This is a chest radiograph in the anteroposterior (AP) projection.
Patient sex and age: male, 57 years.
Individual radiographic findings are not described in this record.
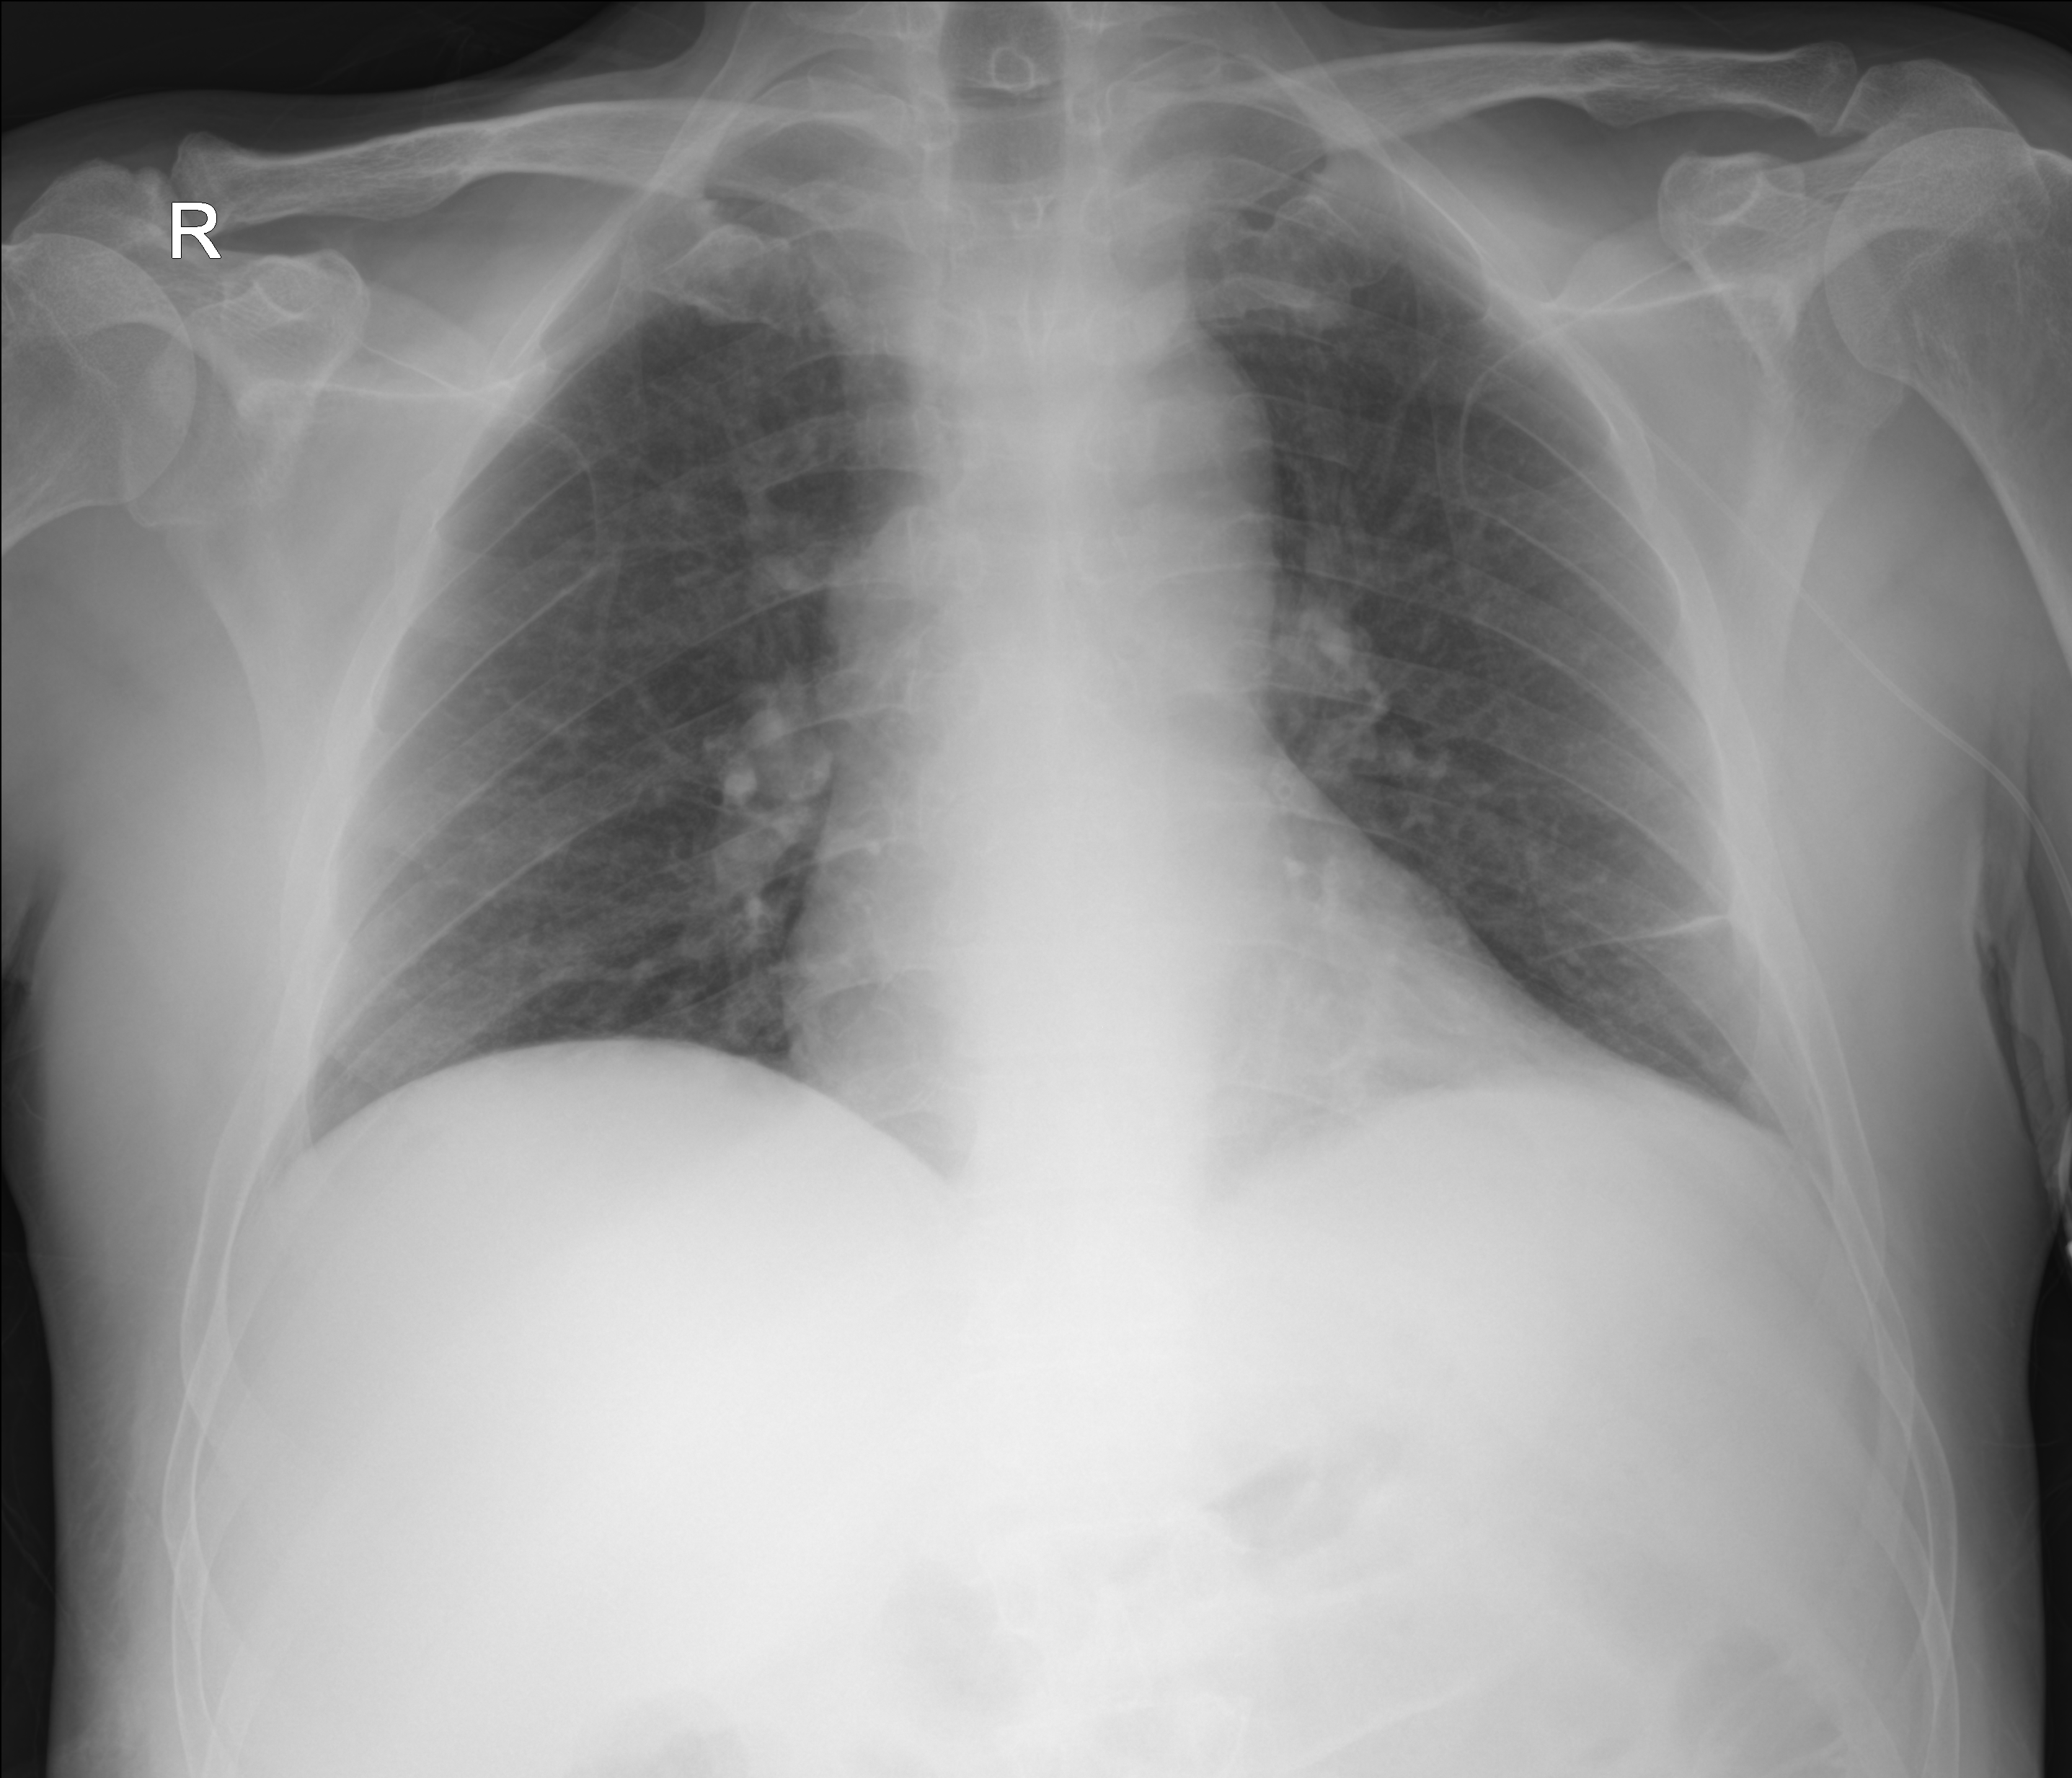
The nasopharyngeal swab was negative for SARS-CoV-2.